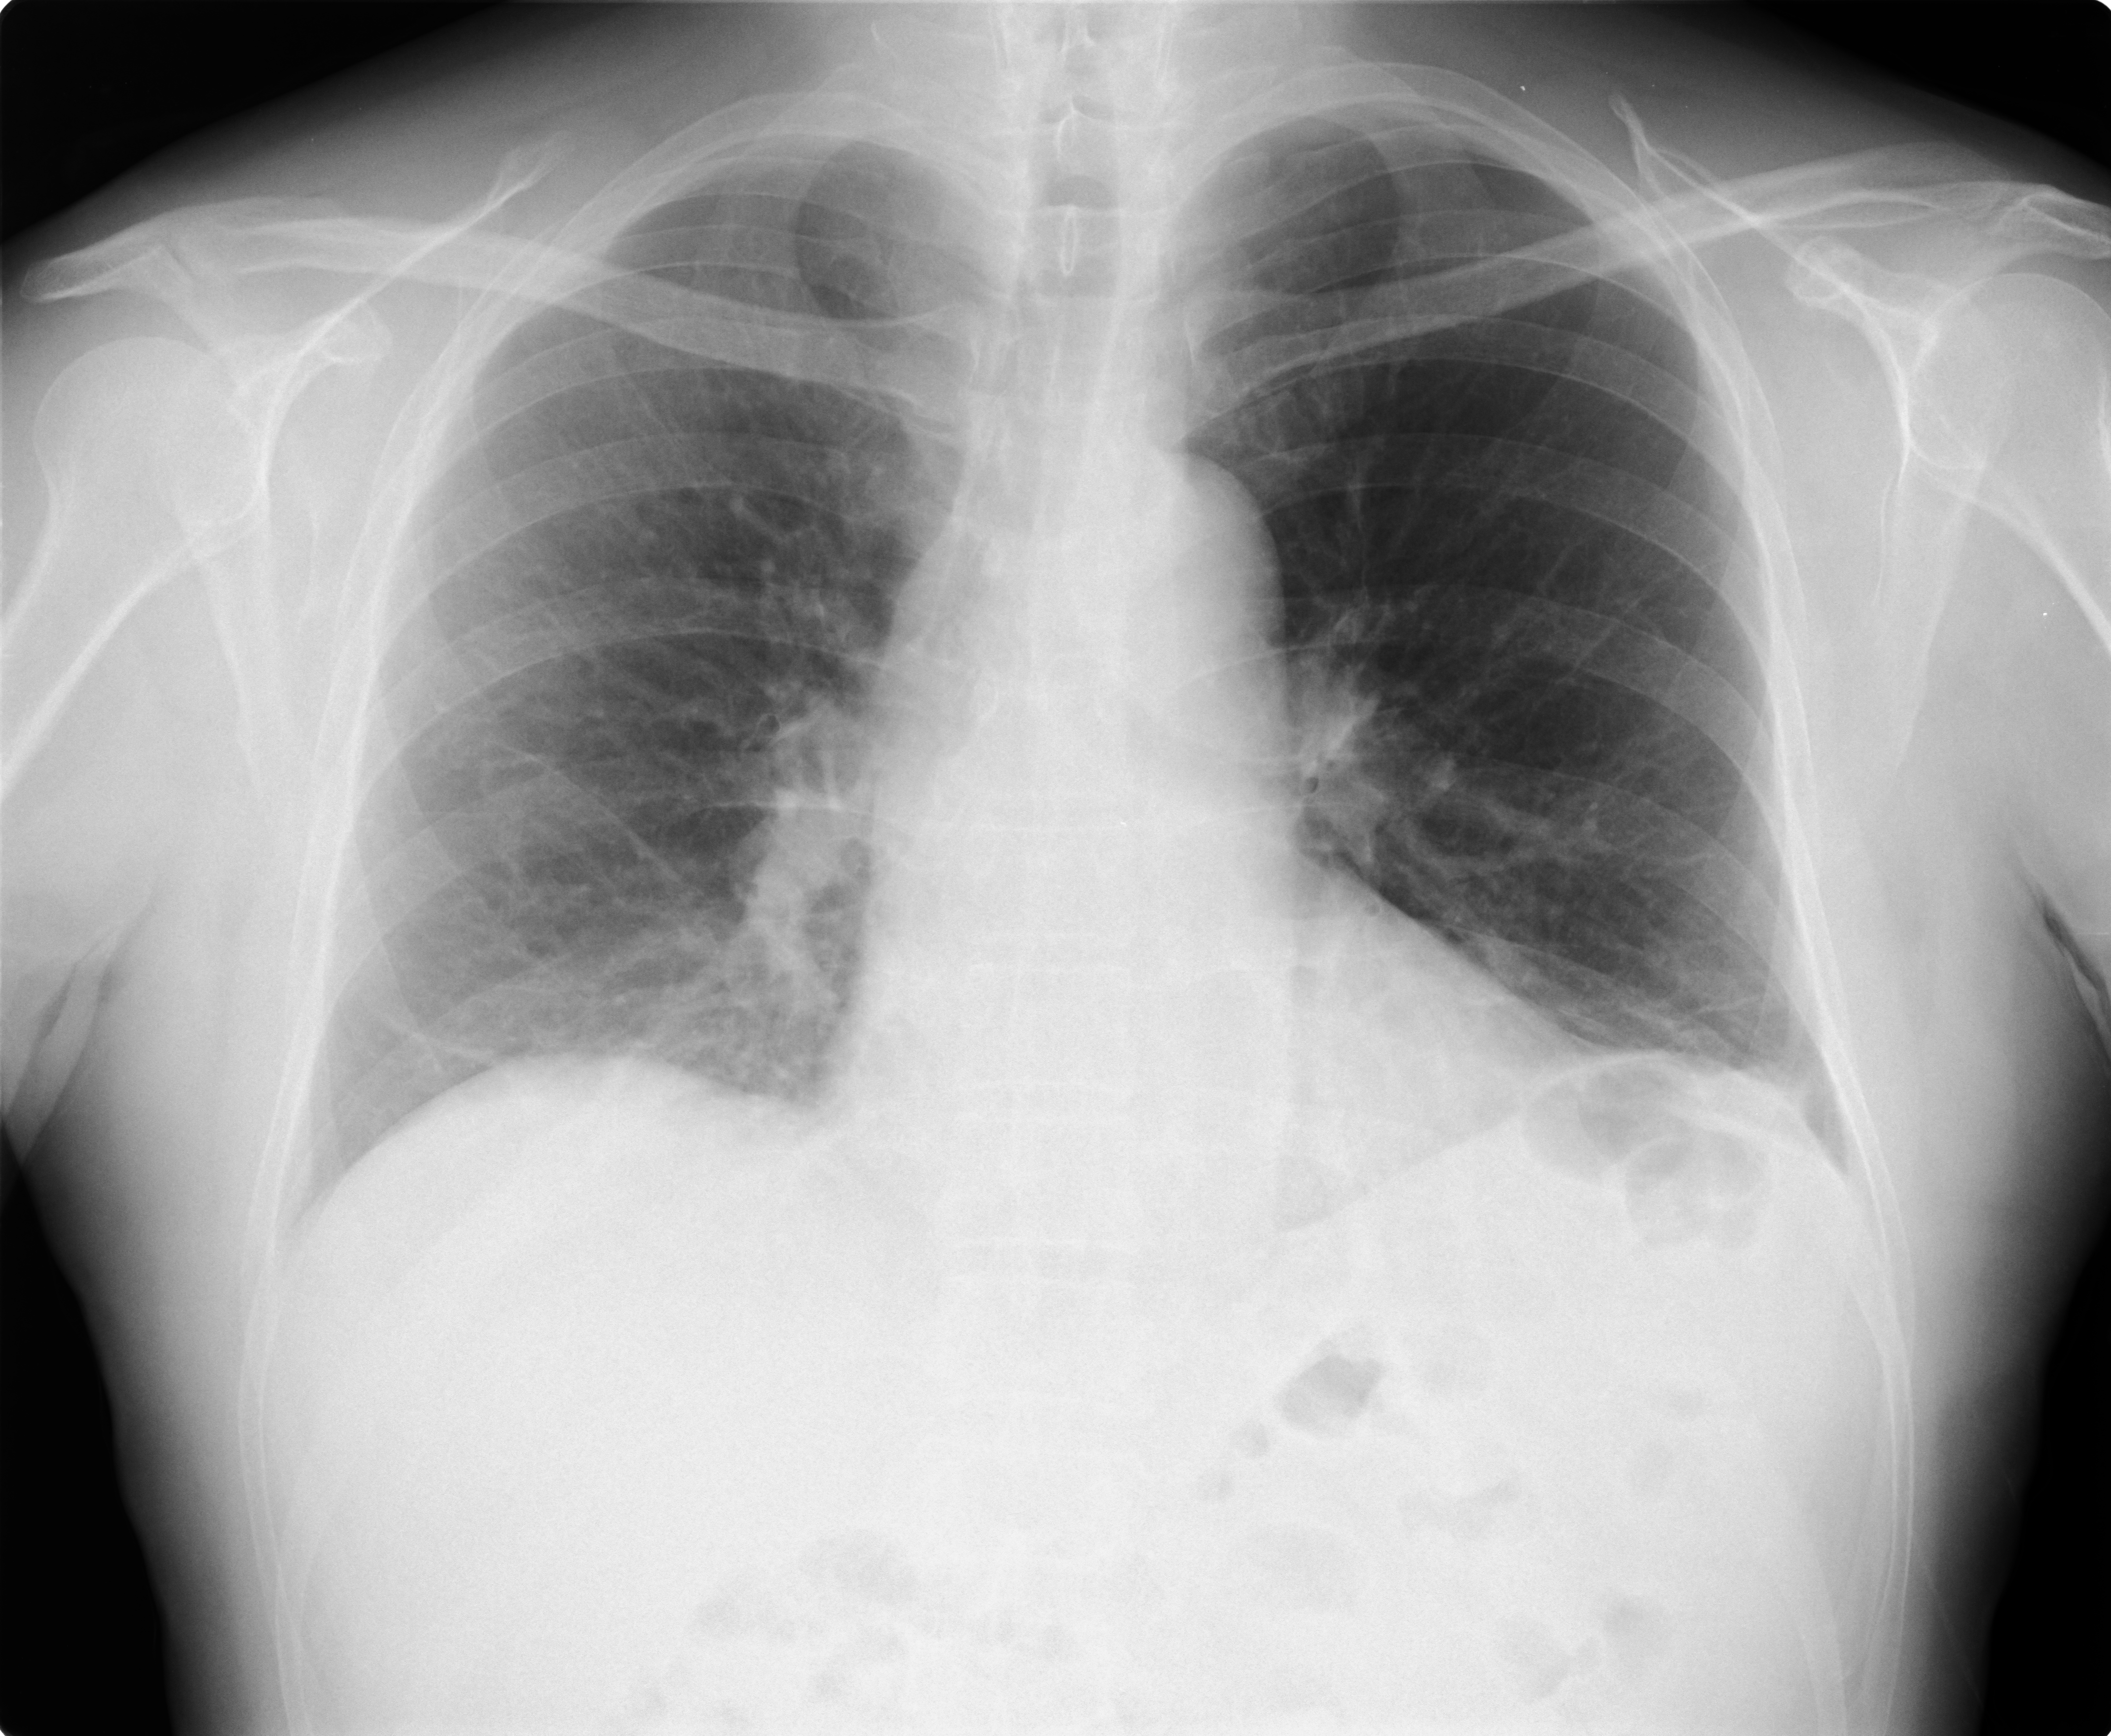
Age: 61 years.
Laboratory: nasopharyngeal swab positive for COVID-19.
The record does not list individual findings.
Study: chest radiograph
Patient sex: male
Radiologists' label: radiological finding recorded